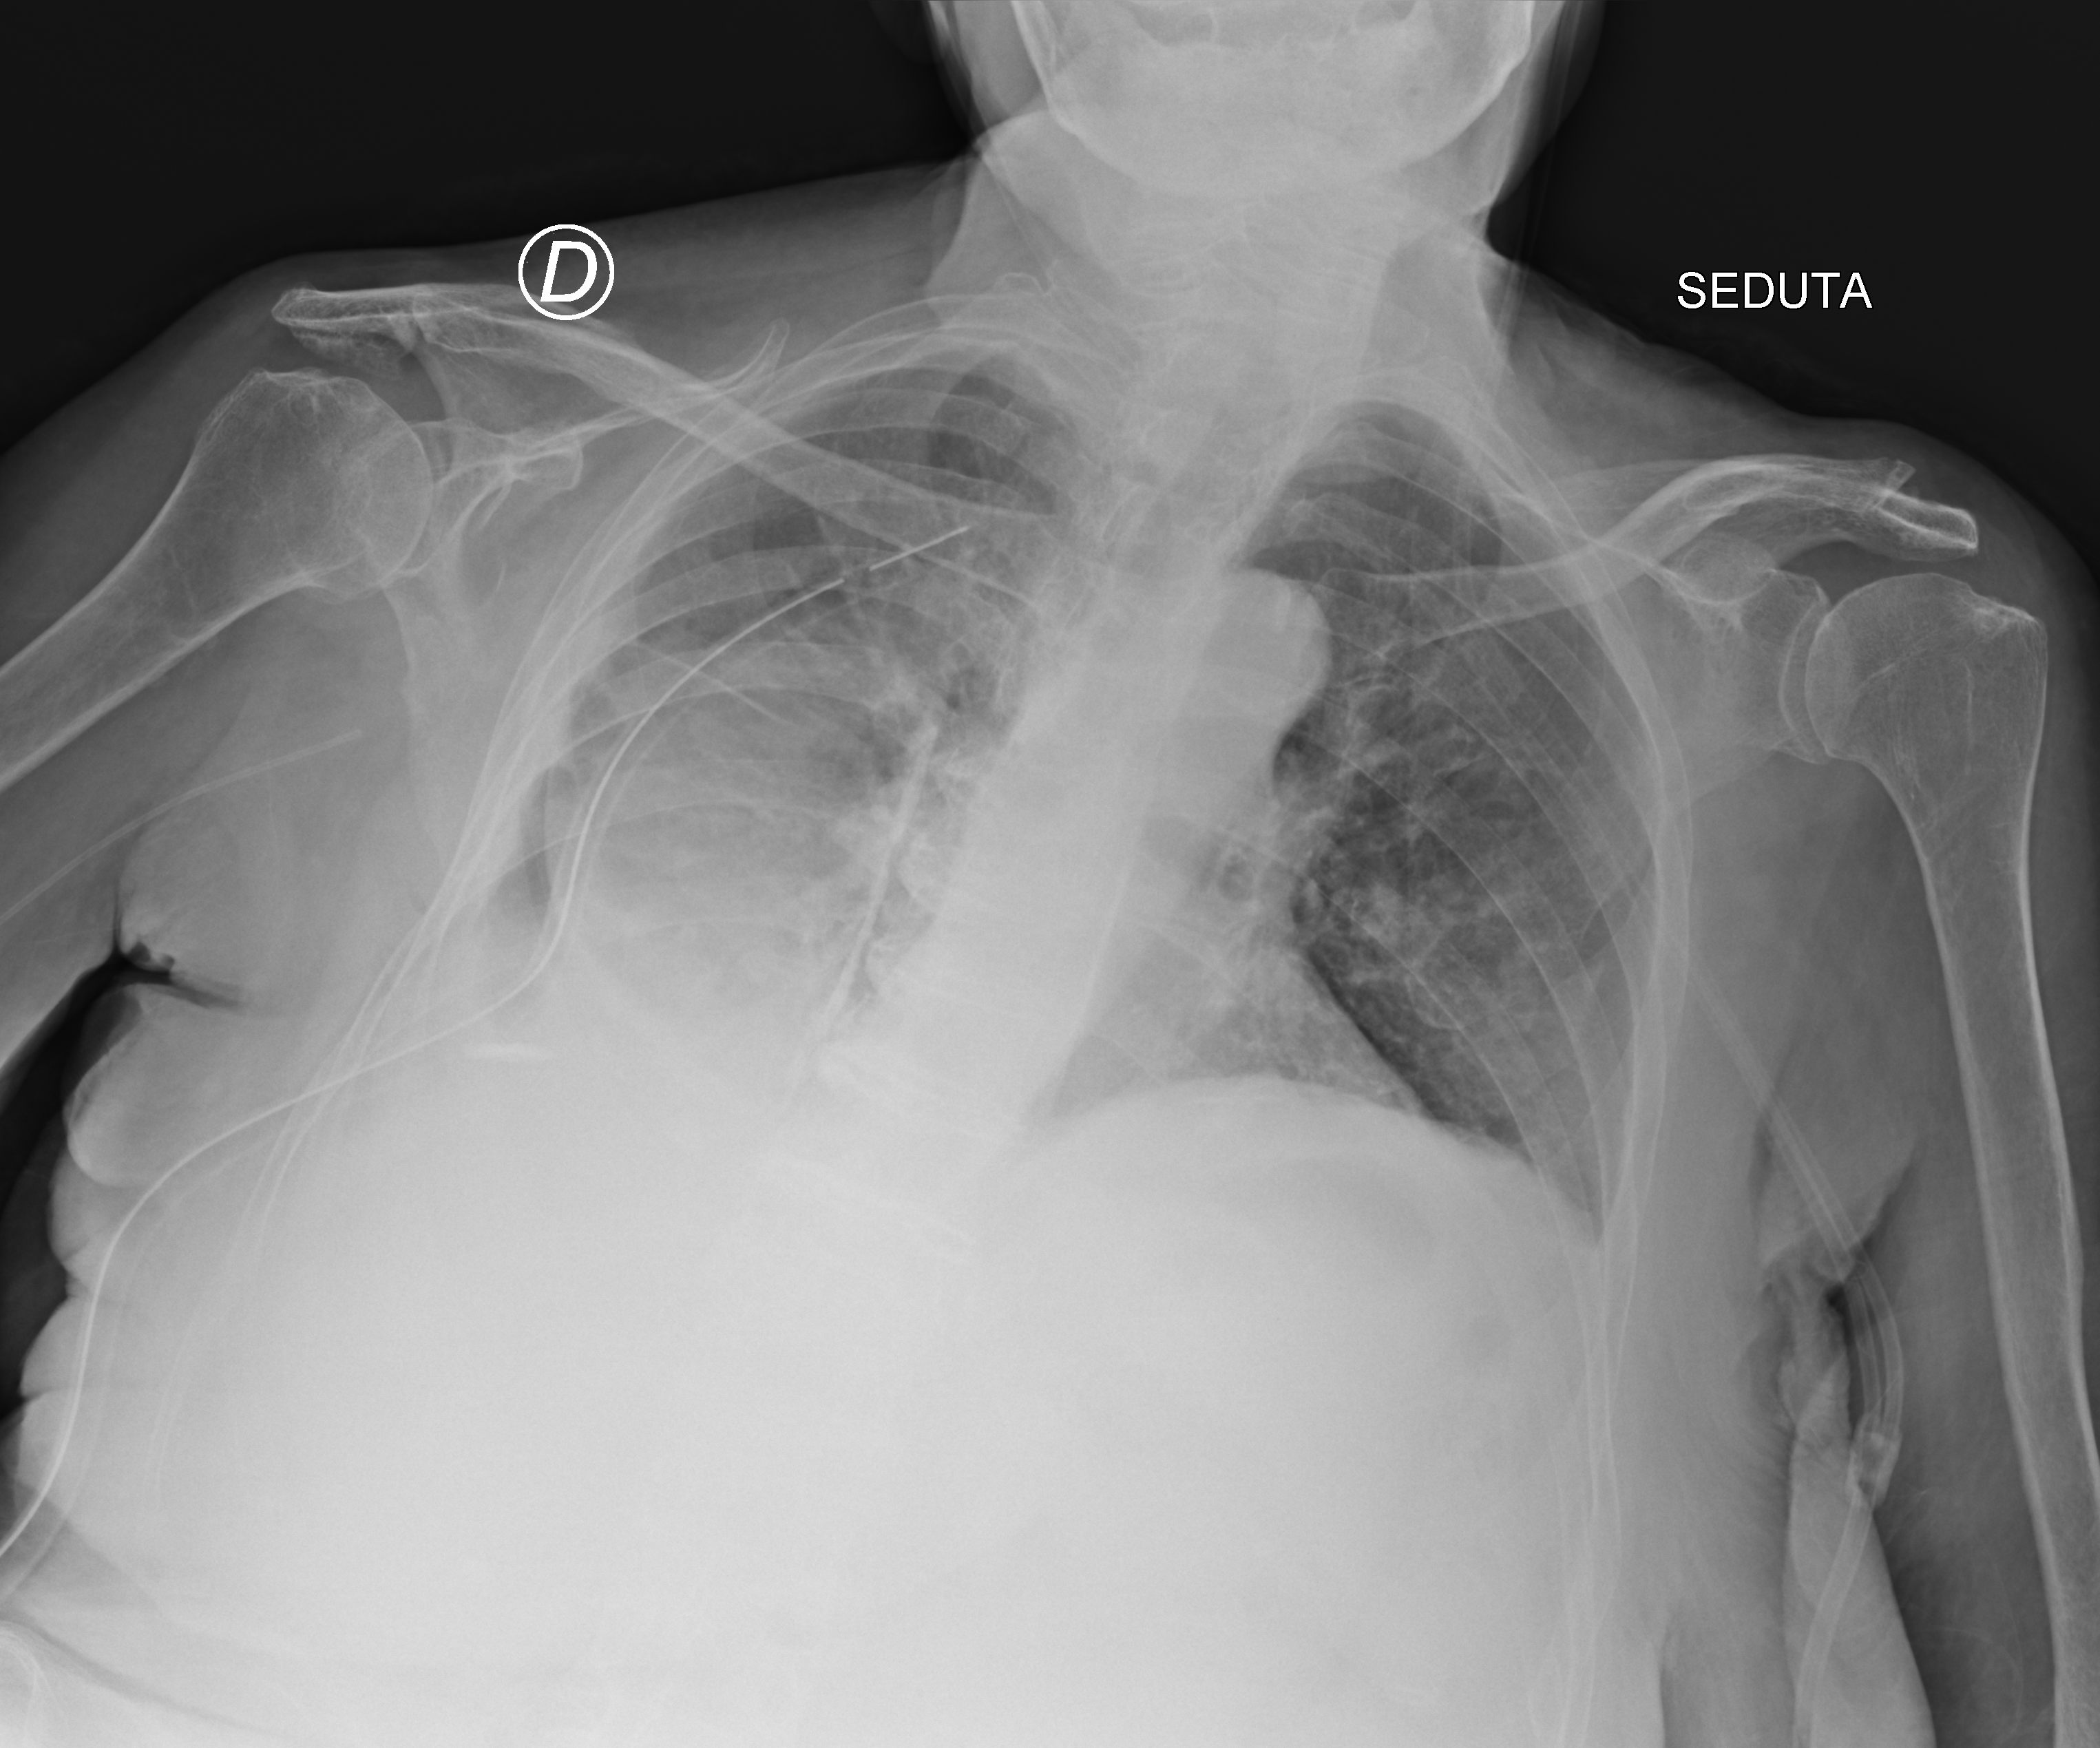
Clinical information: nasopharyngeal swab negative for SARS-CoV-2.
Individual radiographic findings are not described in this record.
CXR, anteroposterior (AP).
A radiological abnormality was recorded.